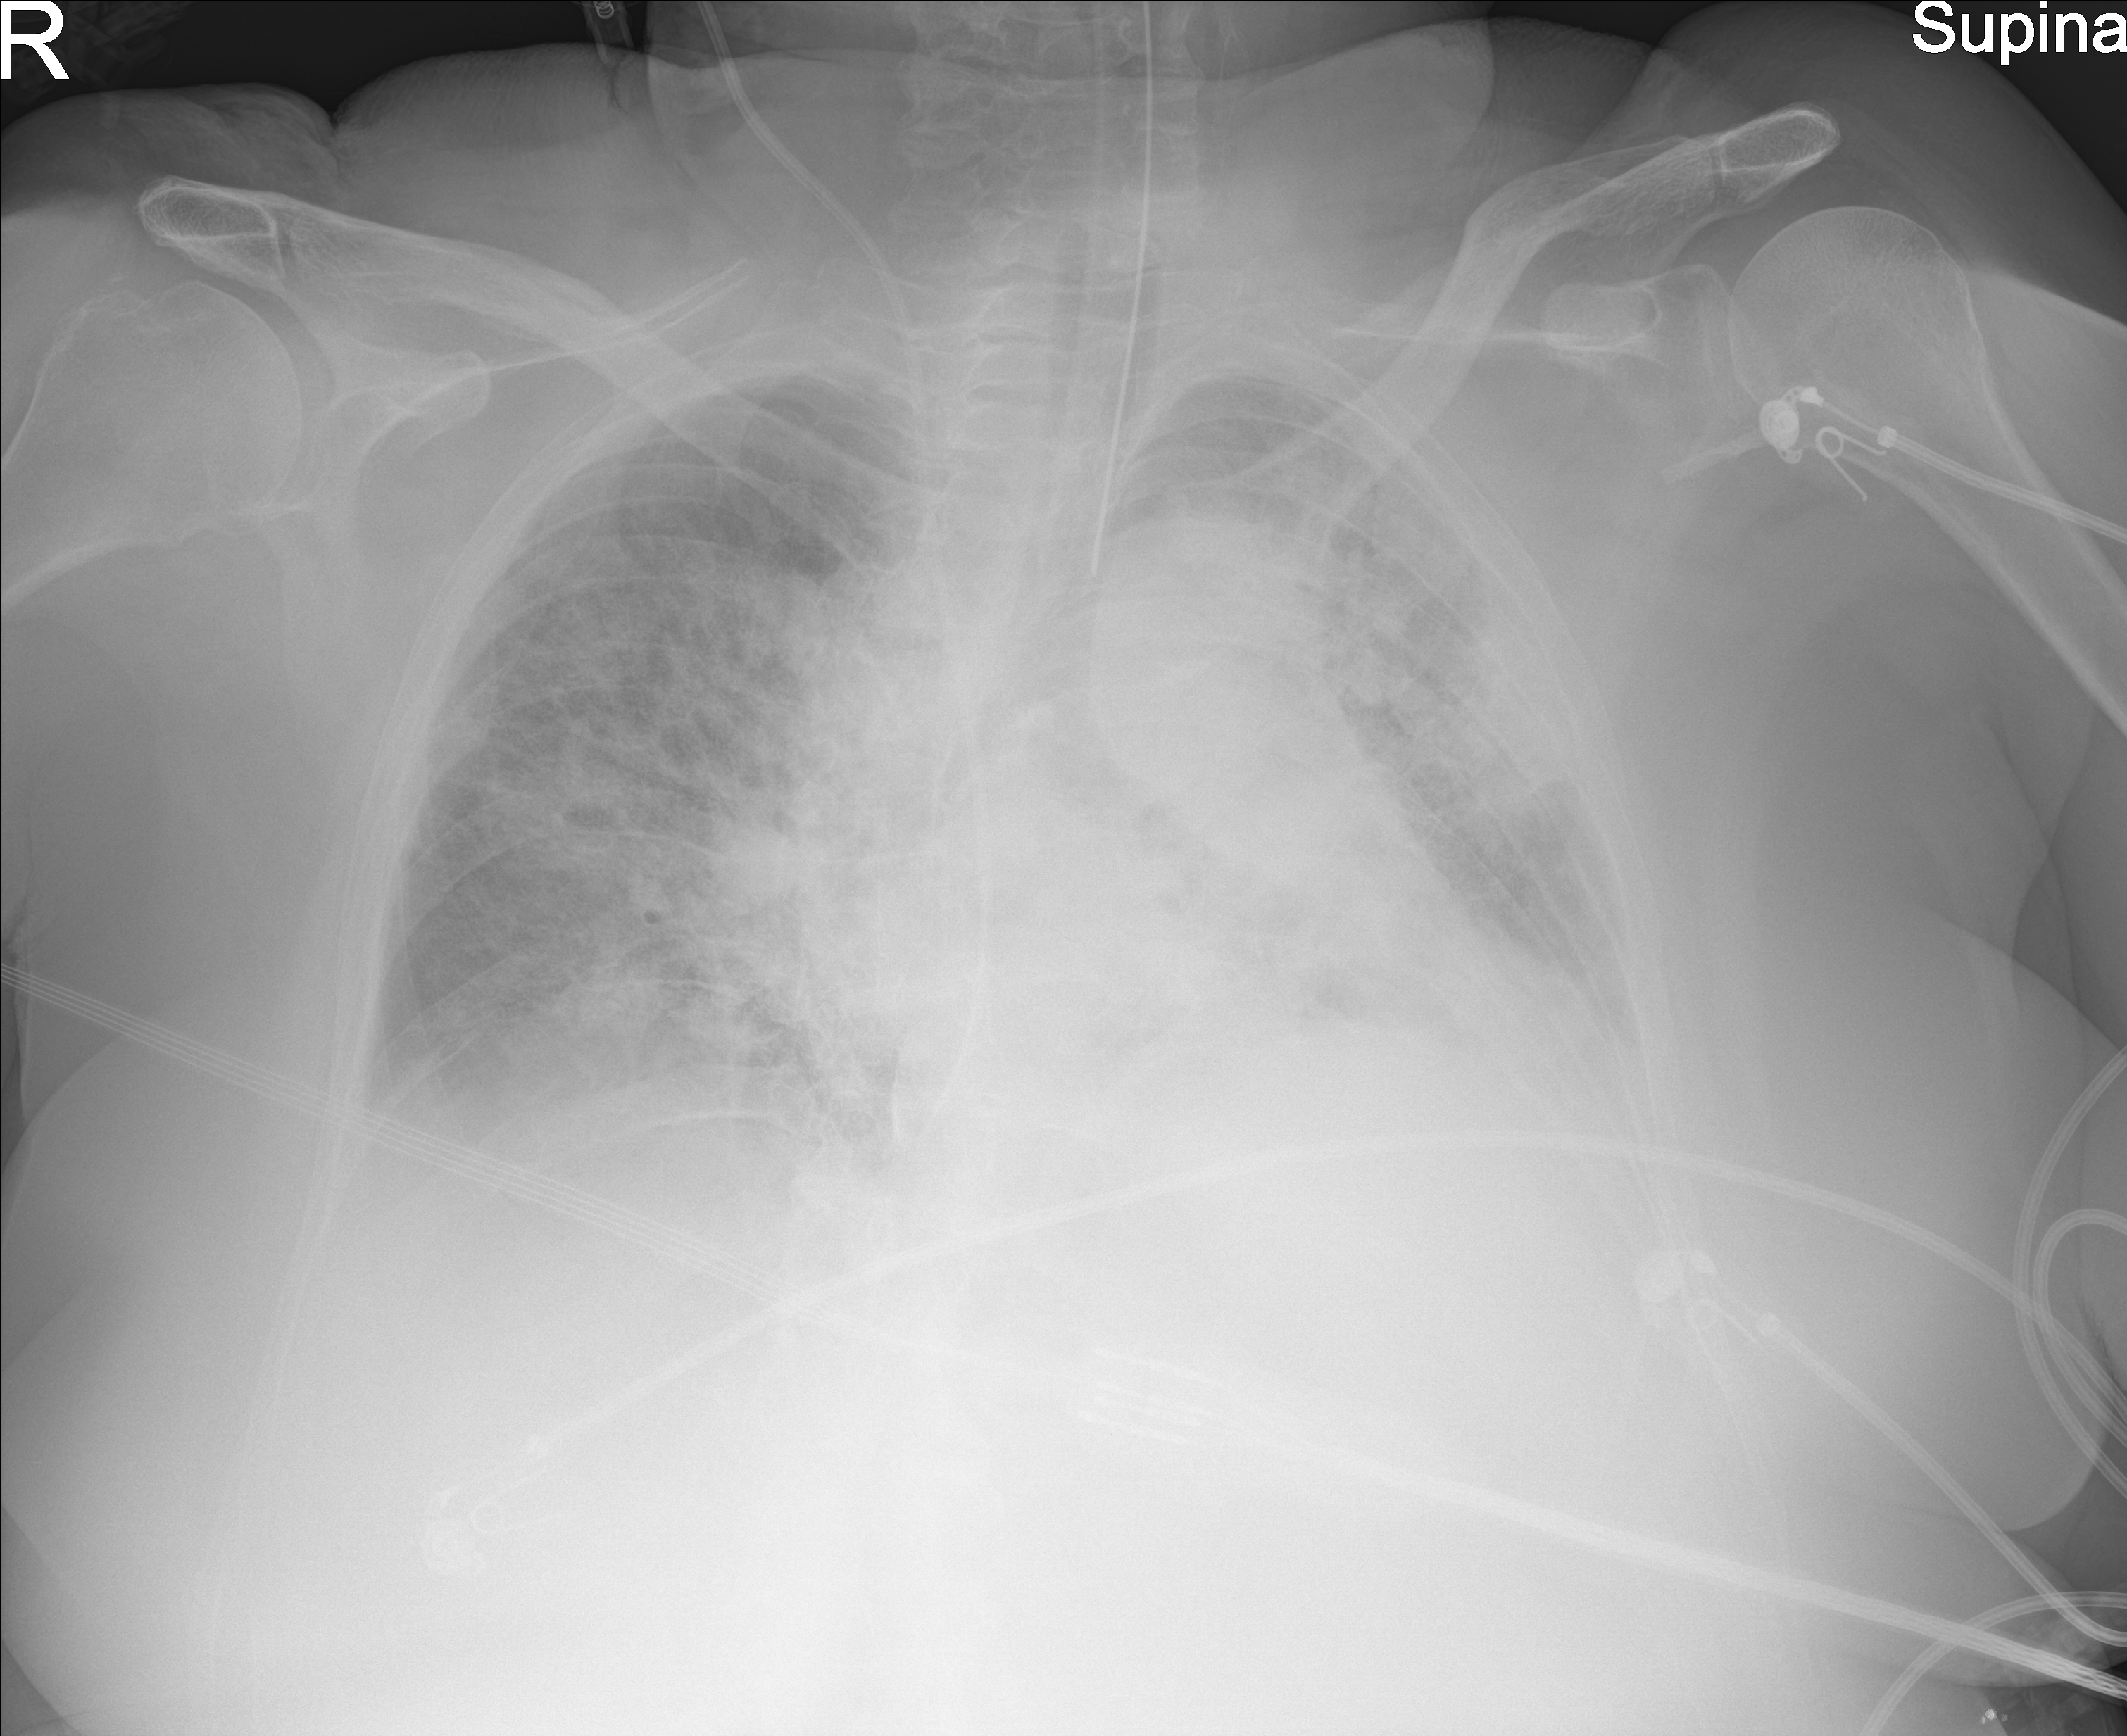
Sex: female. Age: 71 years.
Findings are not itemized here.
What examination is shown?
Plain film of the chest, AP (anteroposterior) view.
The patient's COVID-19 swab test came back positive.